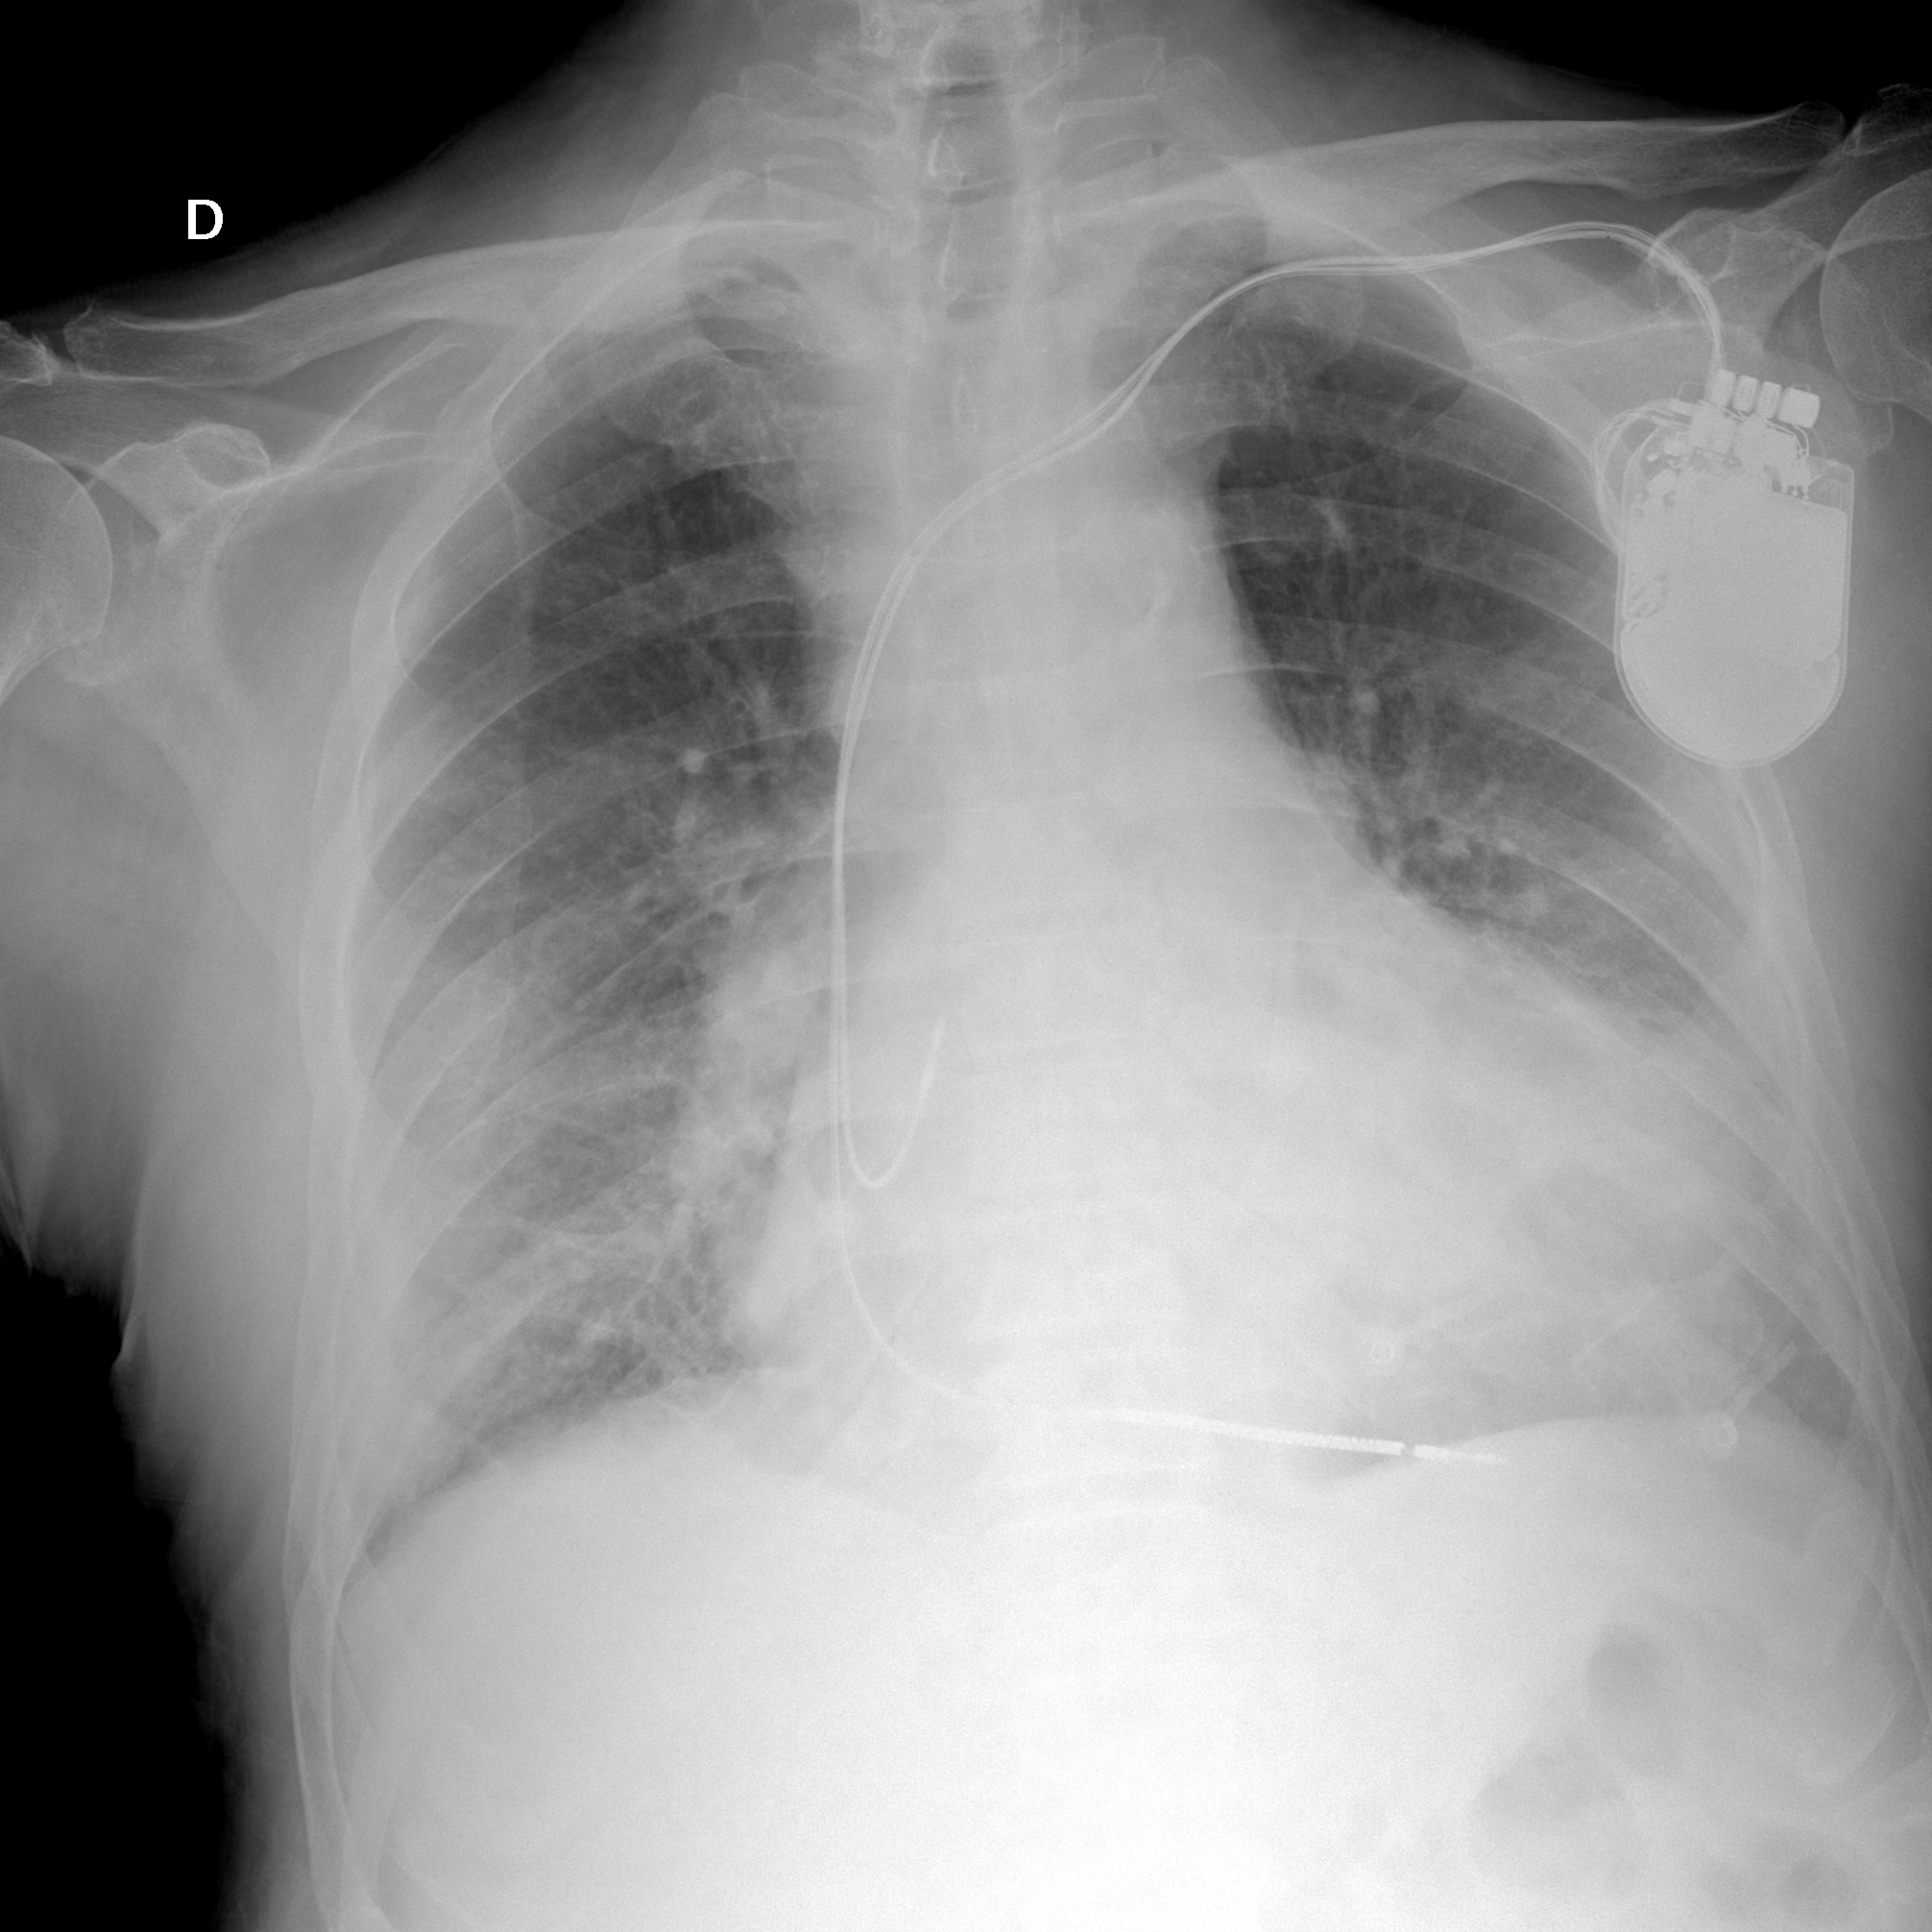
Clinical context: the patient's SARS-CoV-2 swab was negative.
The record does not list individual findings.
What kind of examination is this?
Radiograph of the thorax, anteroposterior (AP) projection.
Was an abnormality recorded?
Yes. The examination was classed as showing a radiological finding.